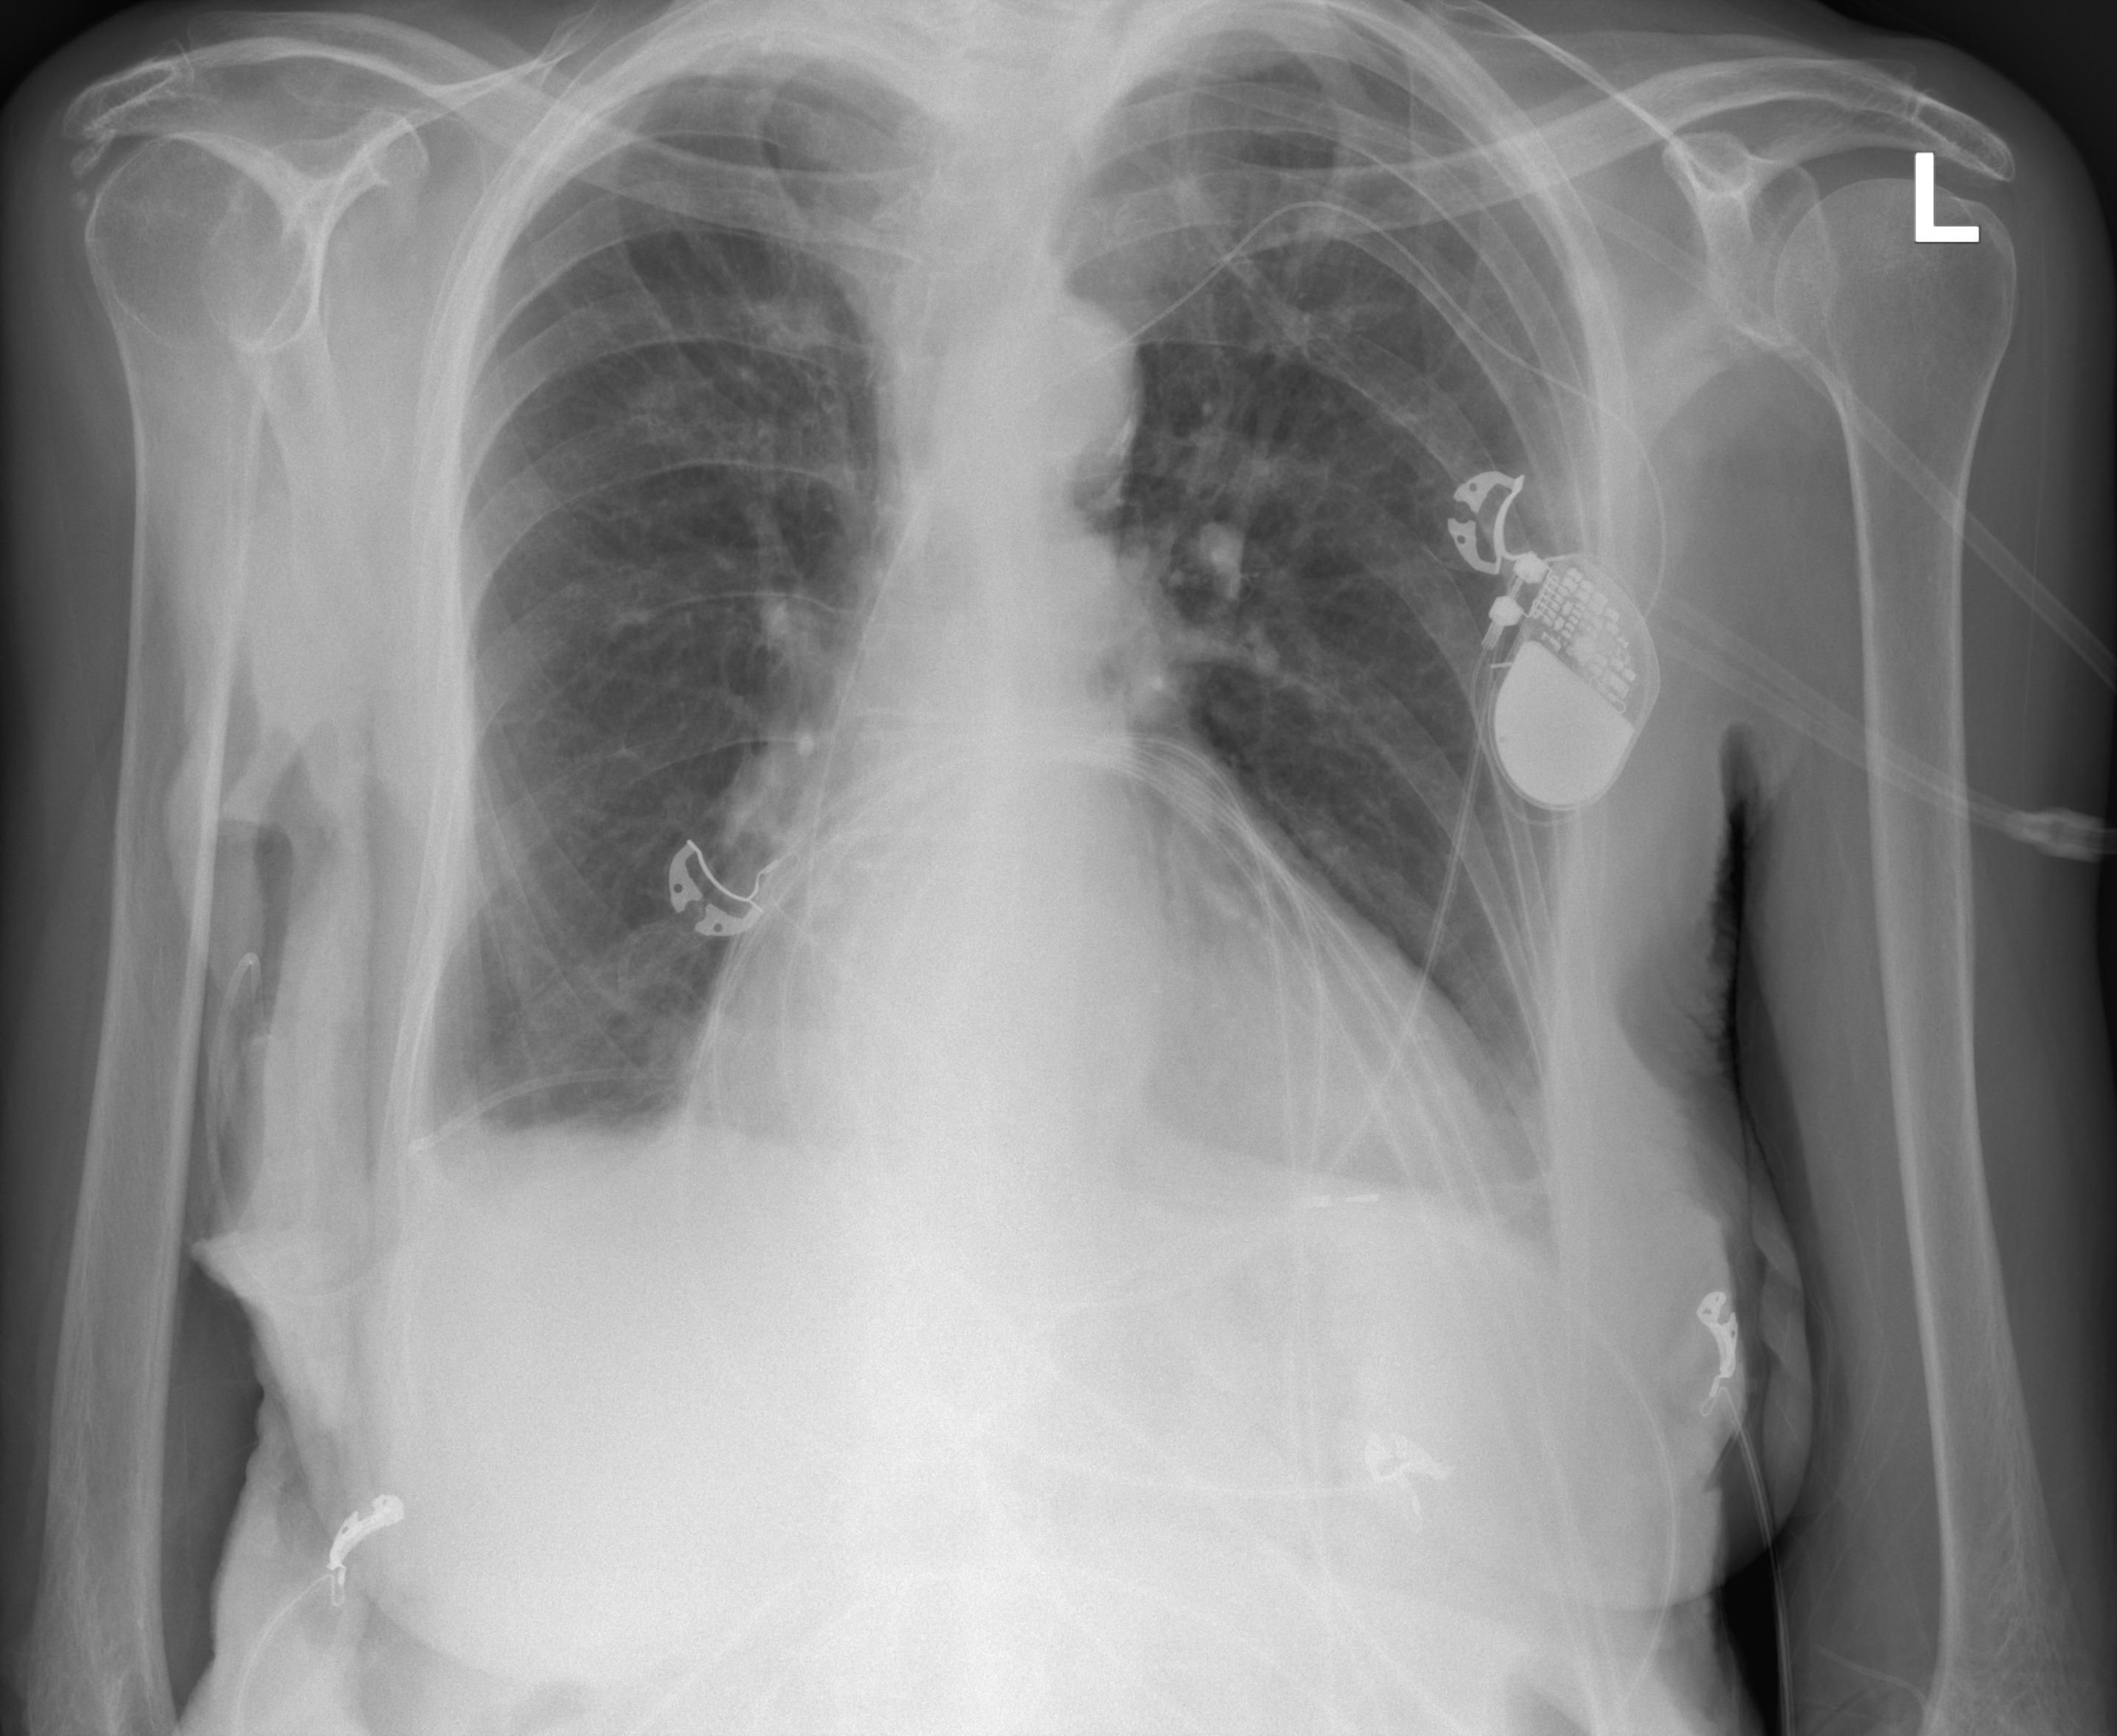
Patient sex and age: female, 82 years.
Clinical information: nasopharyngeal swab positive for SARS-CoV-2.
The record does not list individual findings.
This is a chest radiograph in the anteroposterior (AP) projection.
The examination was classed as showing a radiological finding.